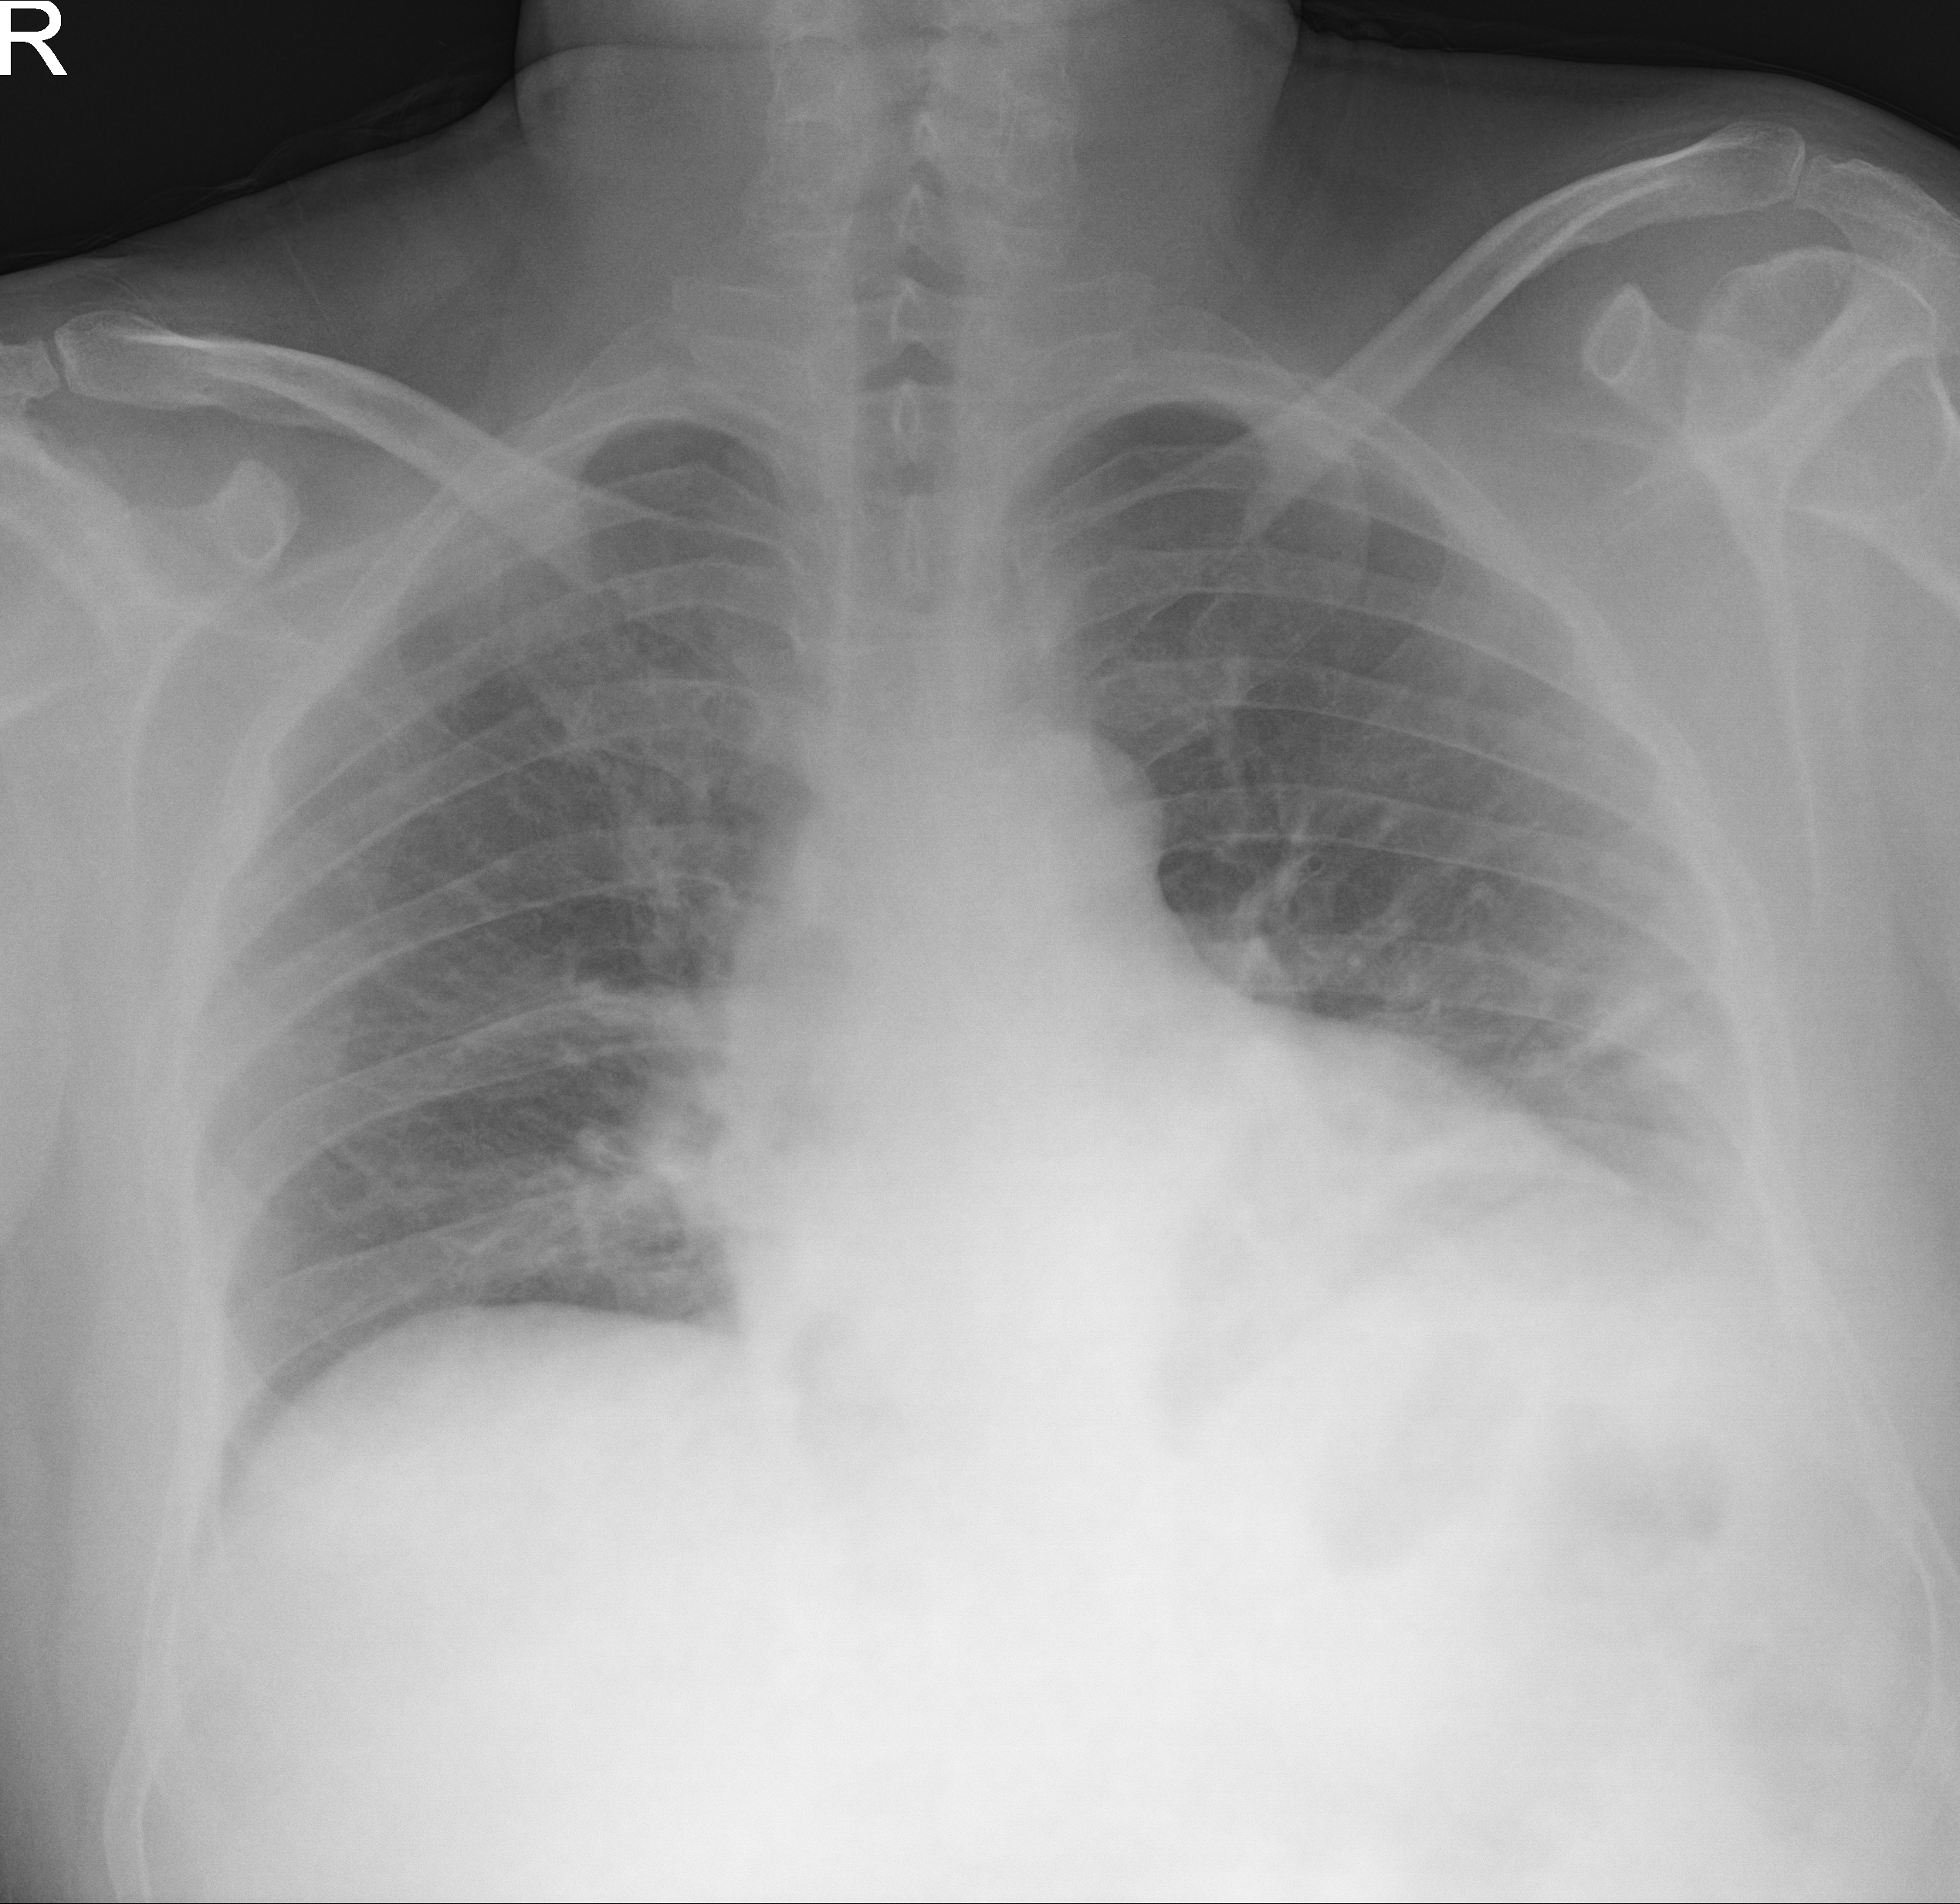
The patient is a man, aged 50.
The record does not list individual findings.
Chest radiograph, AP (anteroposterior) view.
A nasopharyngeal swab confirmed SARS-CoV-2 infection in this patient.